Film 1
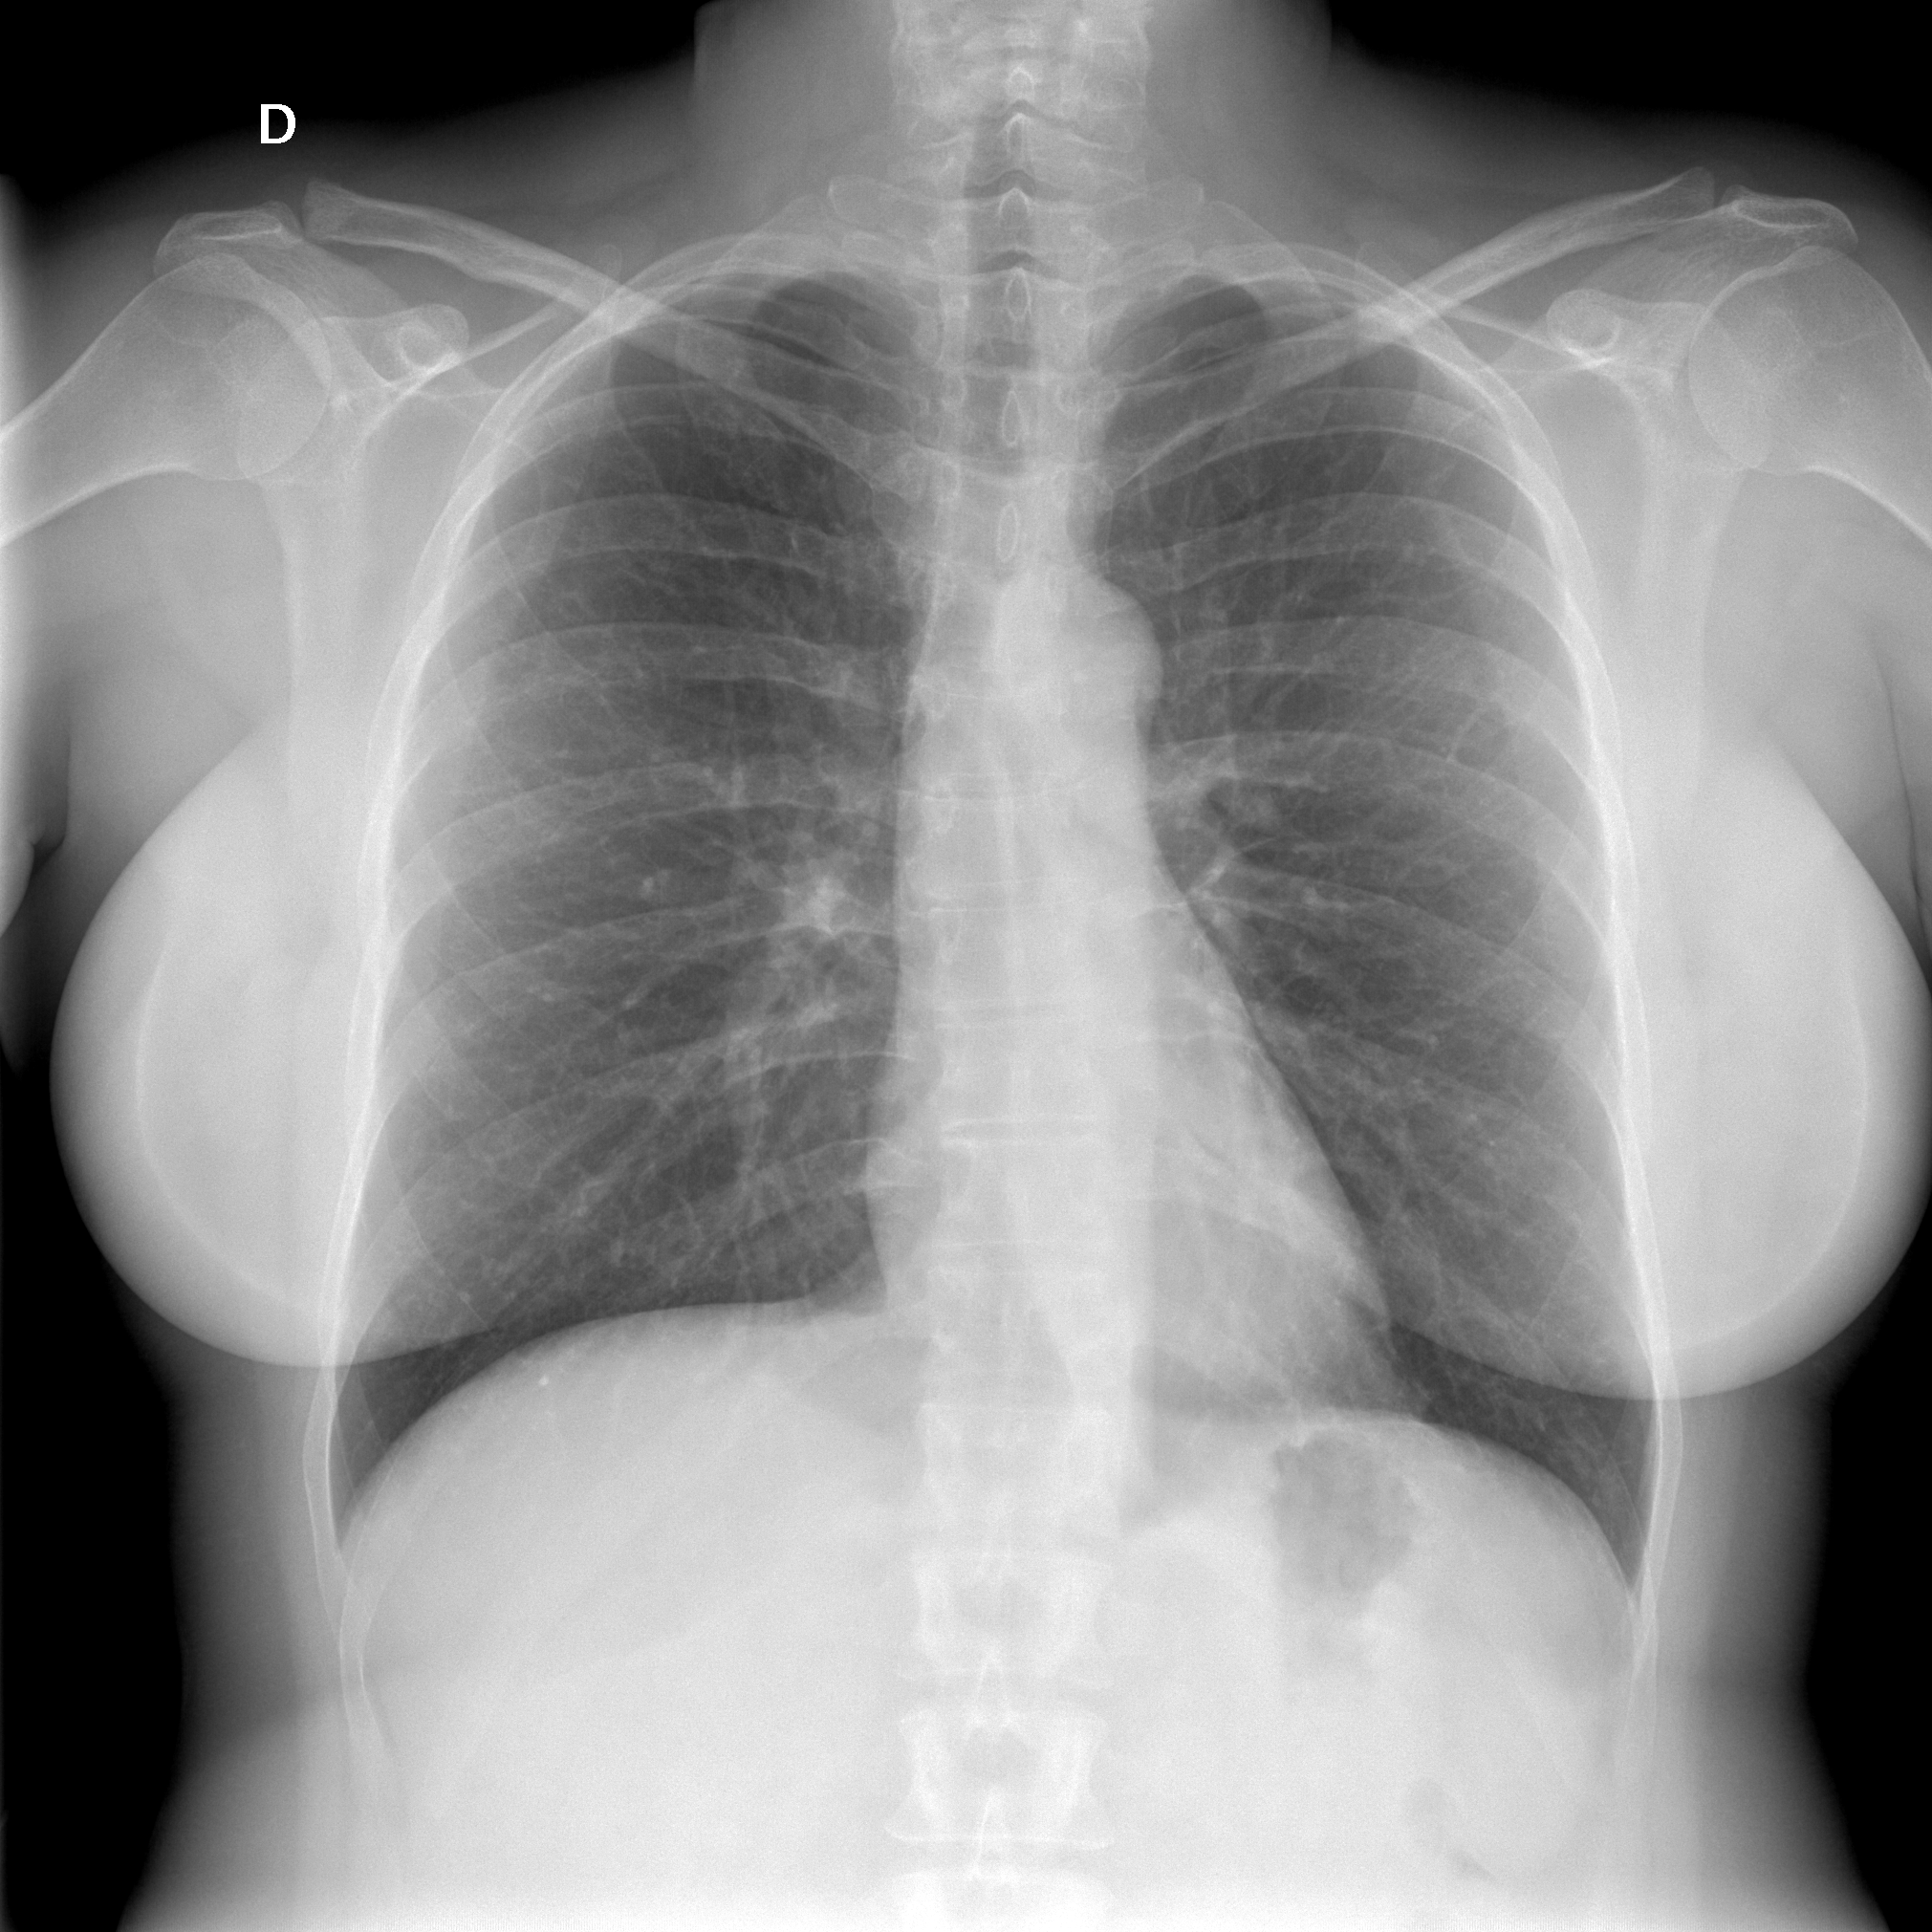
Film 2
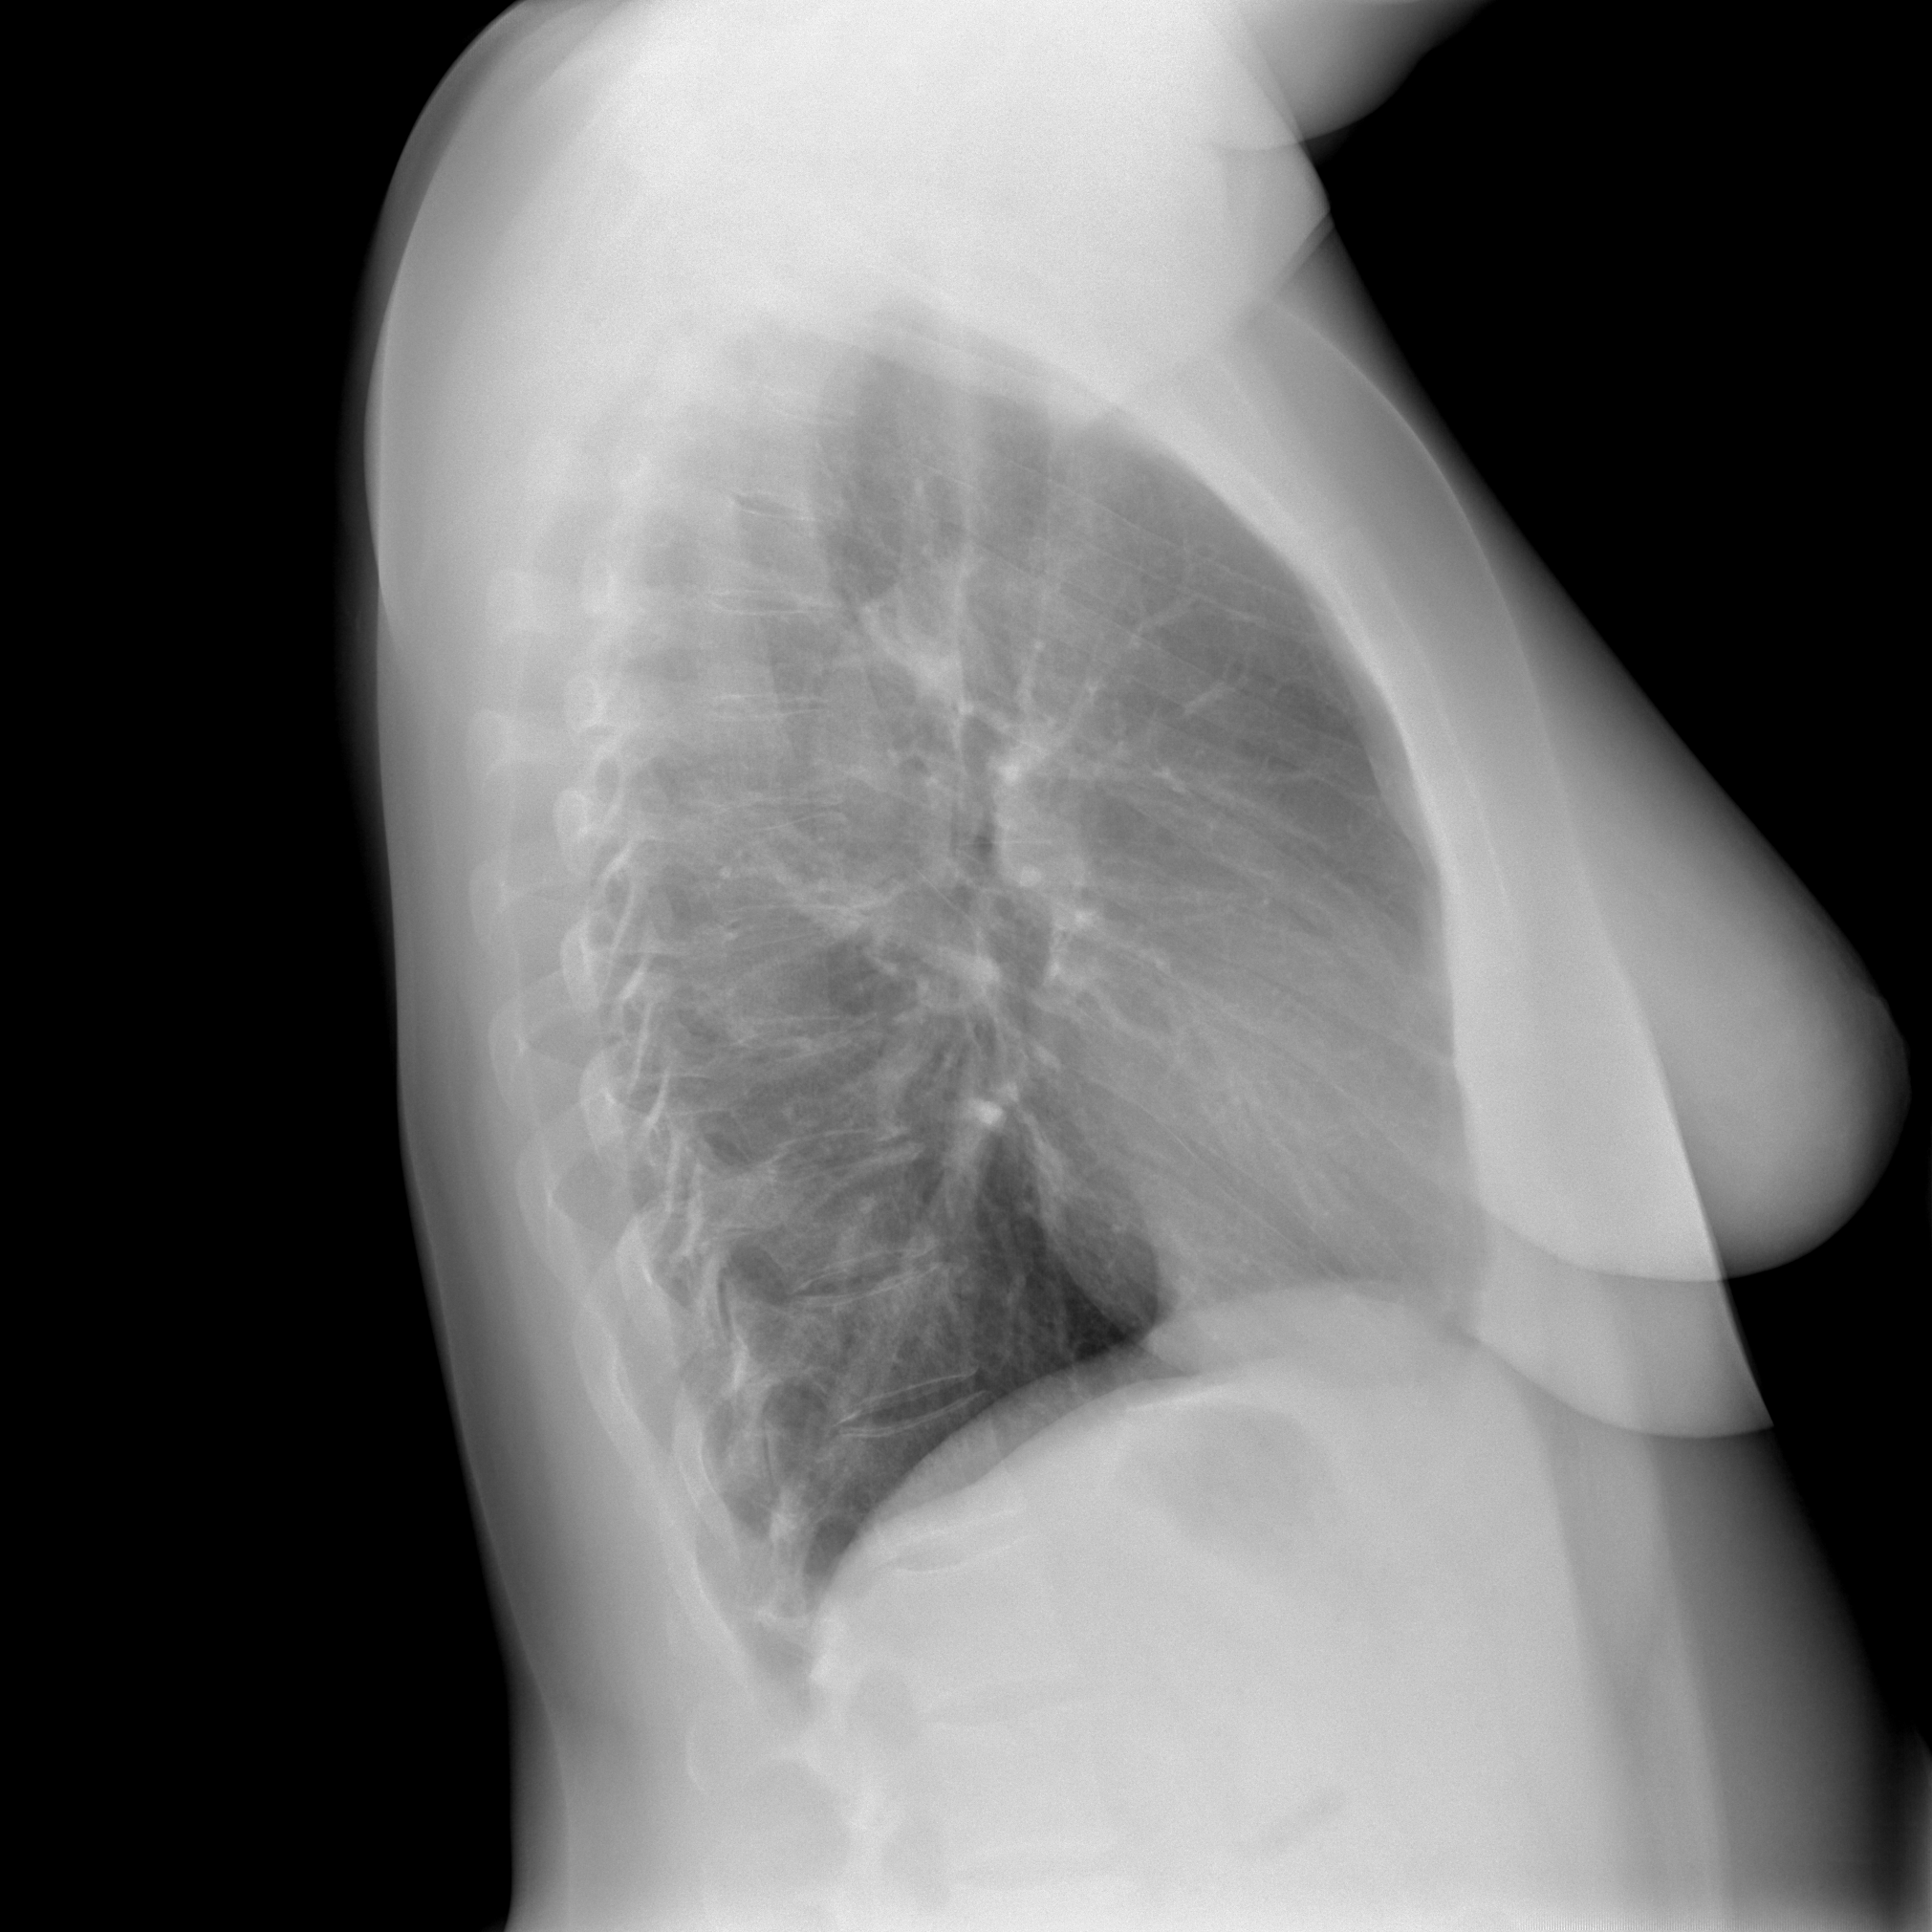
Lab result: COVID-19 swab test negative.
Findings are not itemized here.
{
  "study": "chest radiograph",
  "view": "PA (Film 1), lateral (Film 2)",
  "finding_label": "no apparent lung pathology"
}